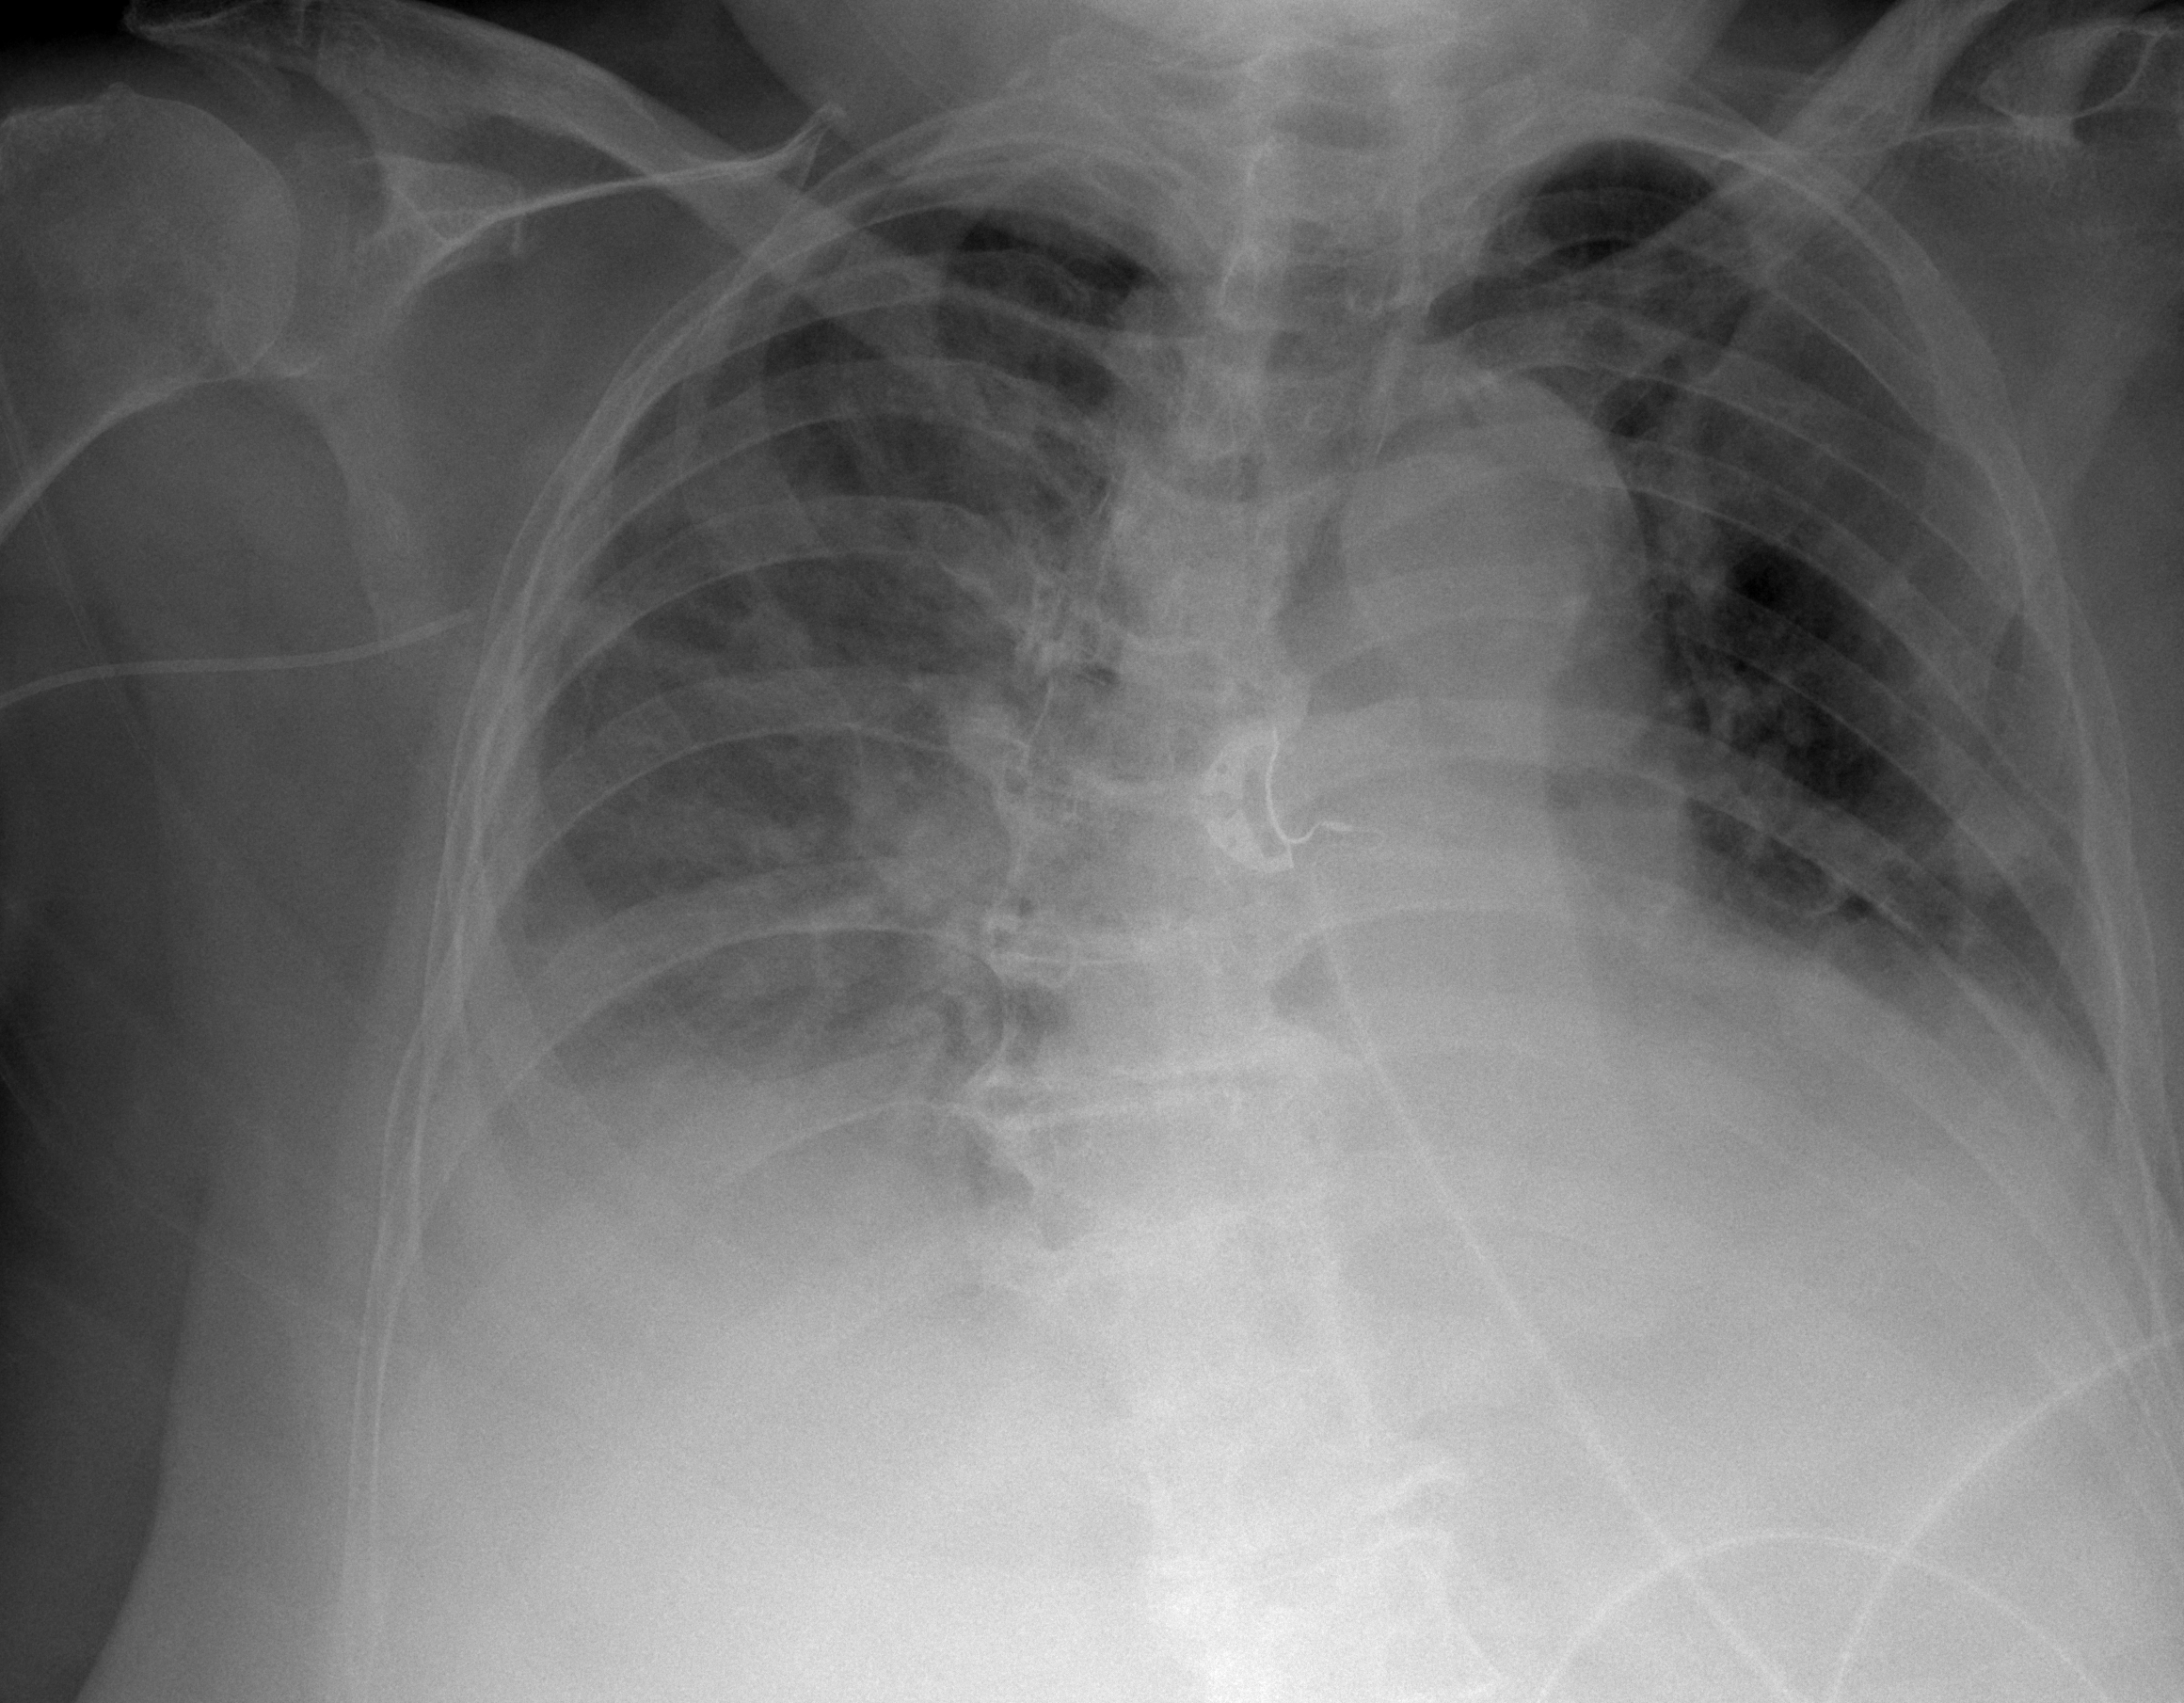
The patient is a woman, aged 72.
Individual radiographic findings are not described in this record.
Examination: chest radiograph, single AP (anteroposterior) view.
The patient's COVID-19 swab test came back positive.
The examination was labelled abnormal.